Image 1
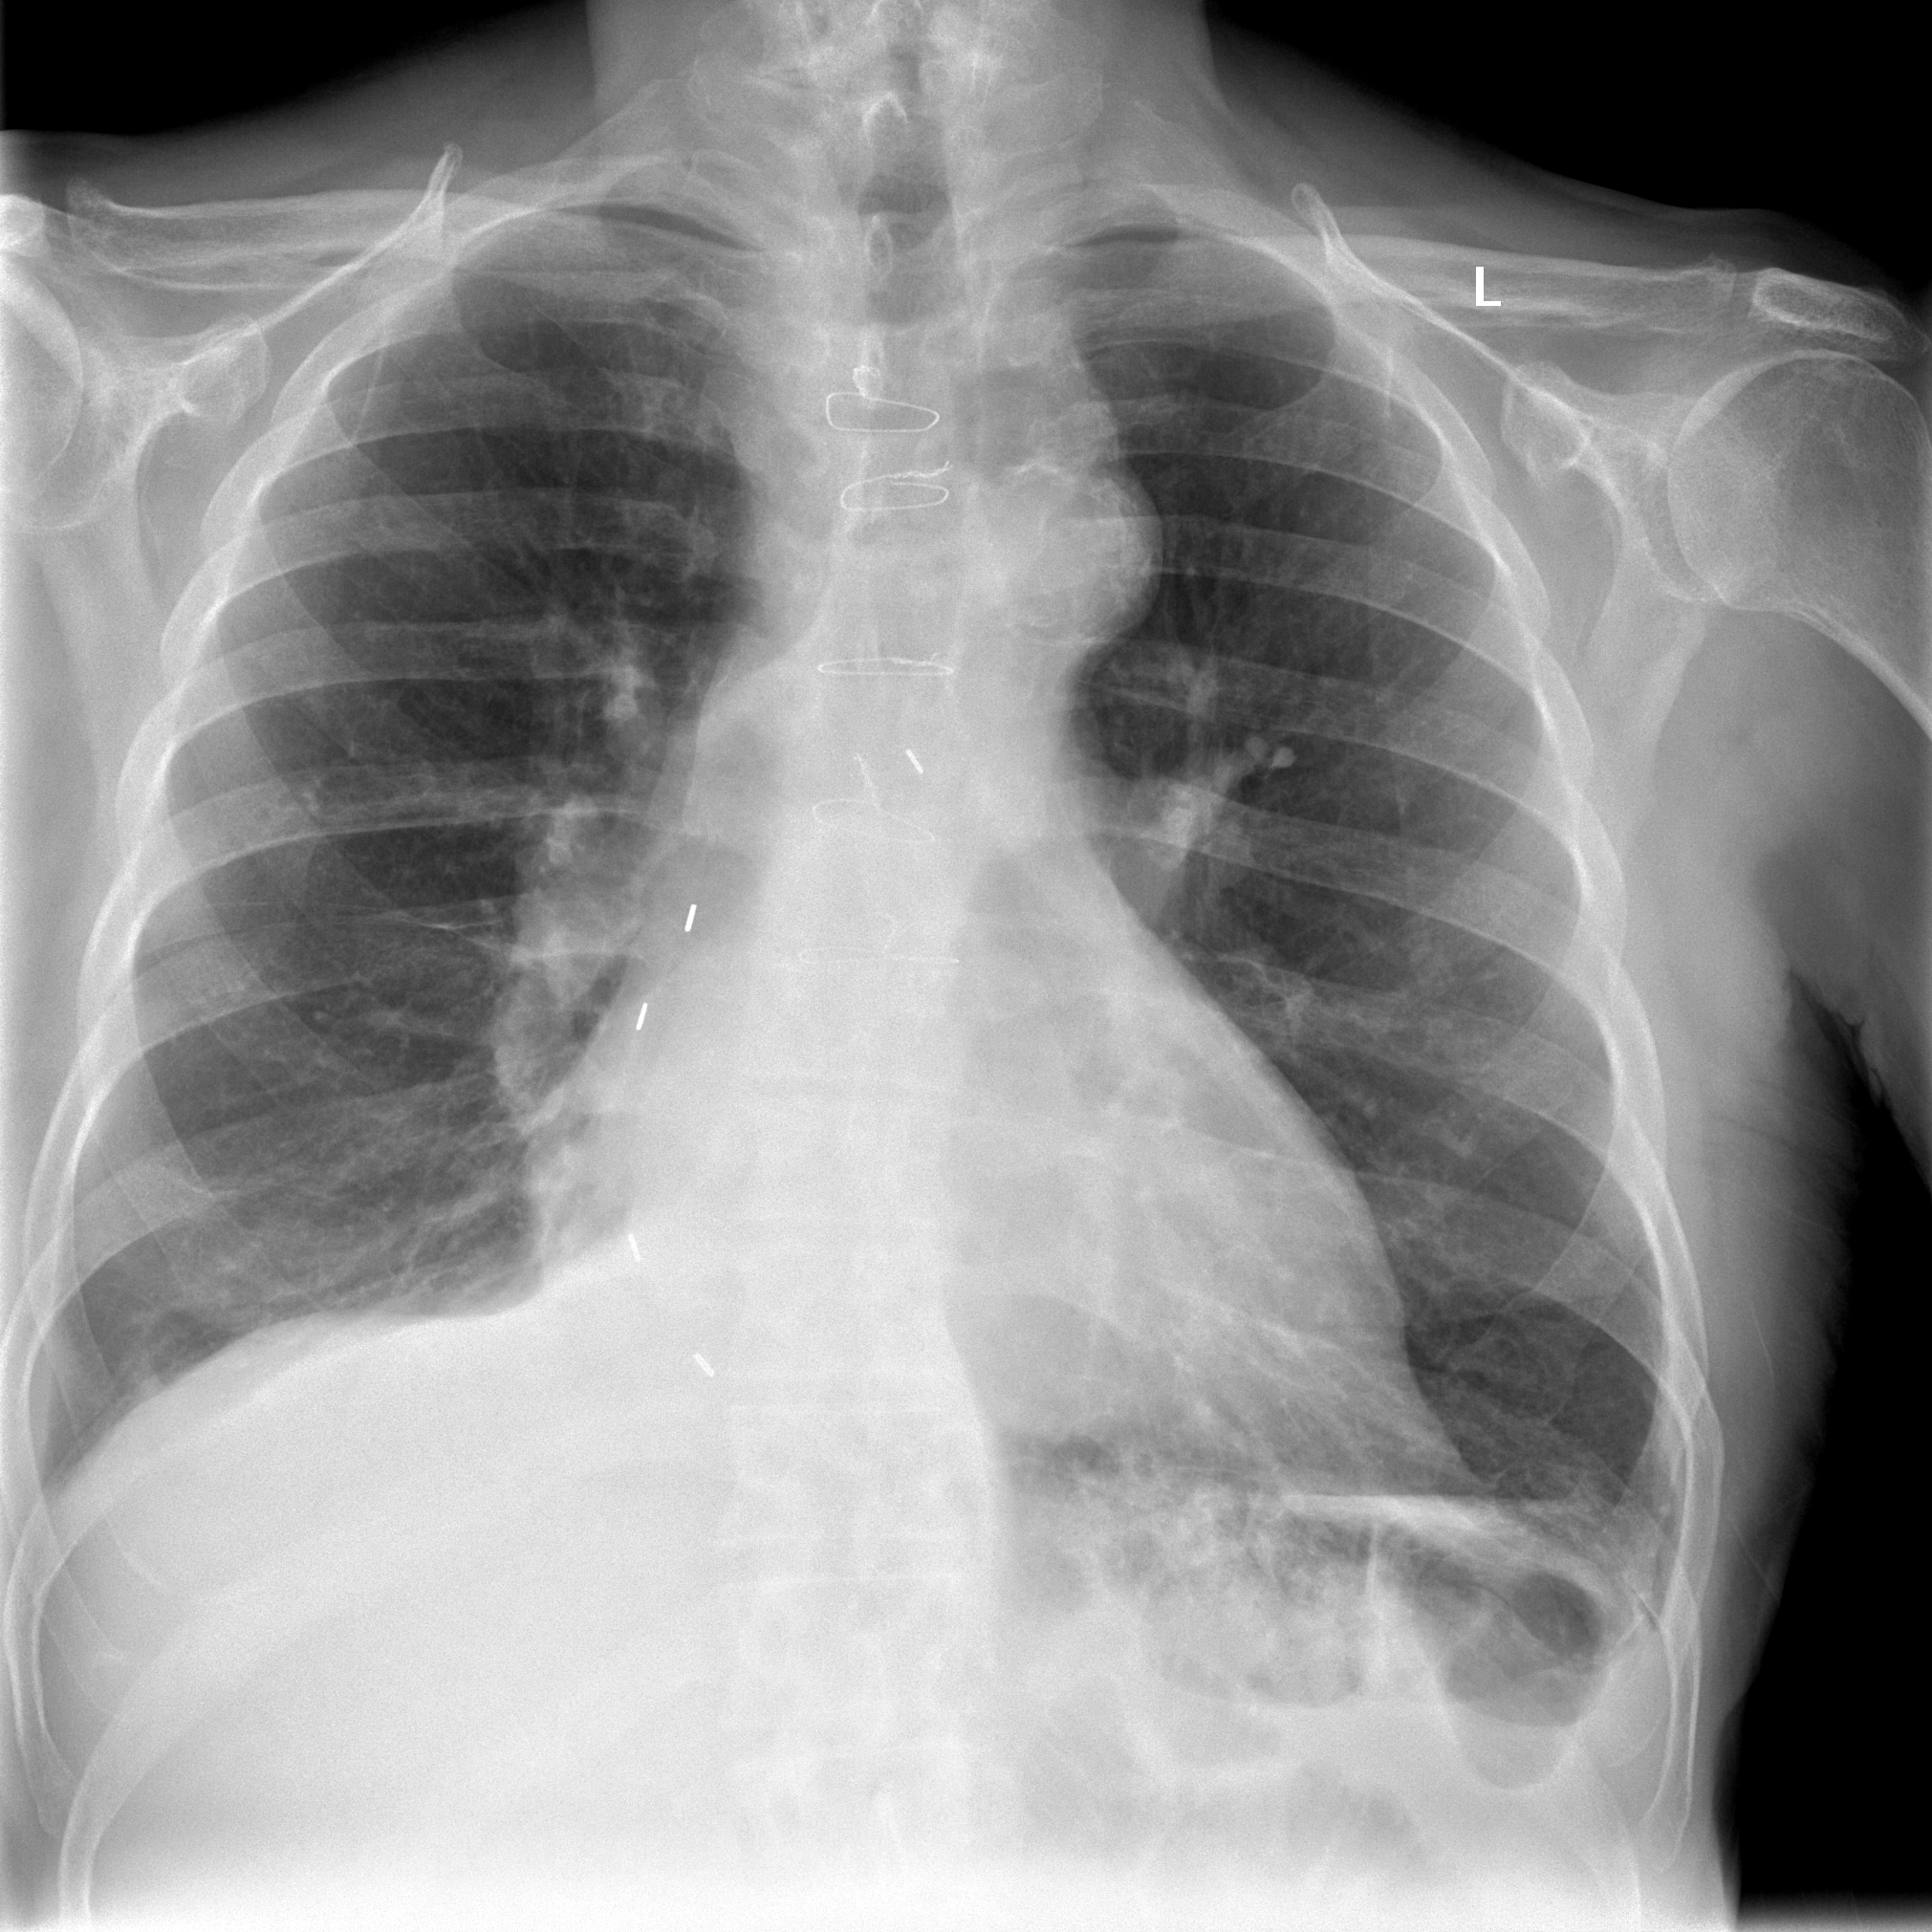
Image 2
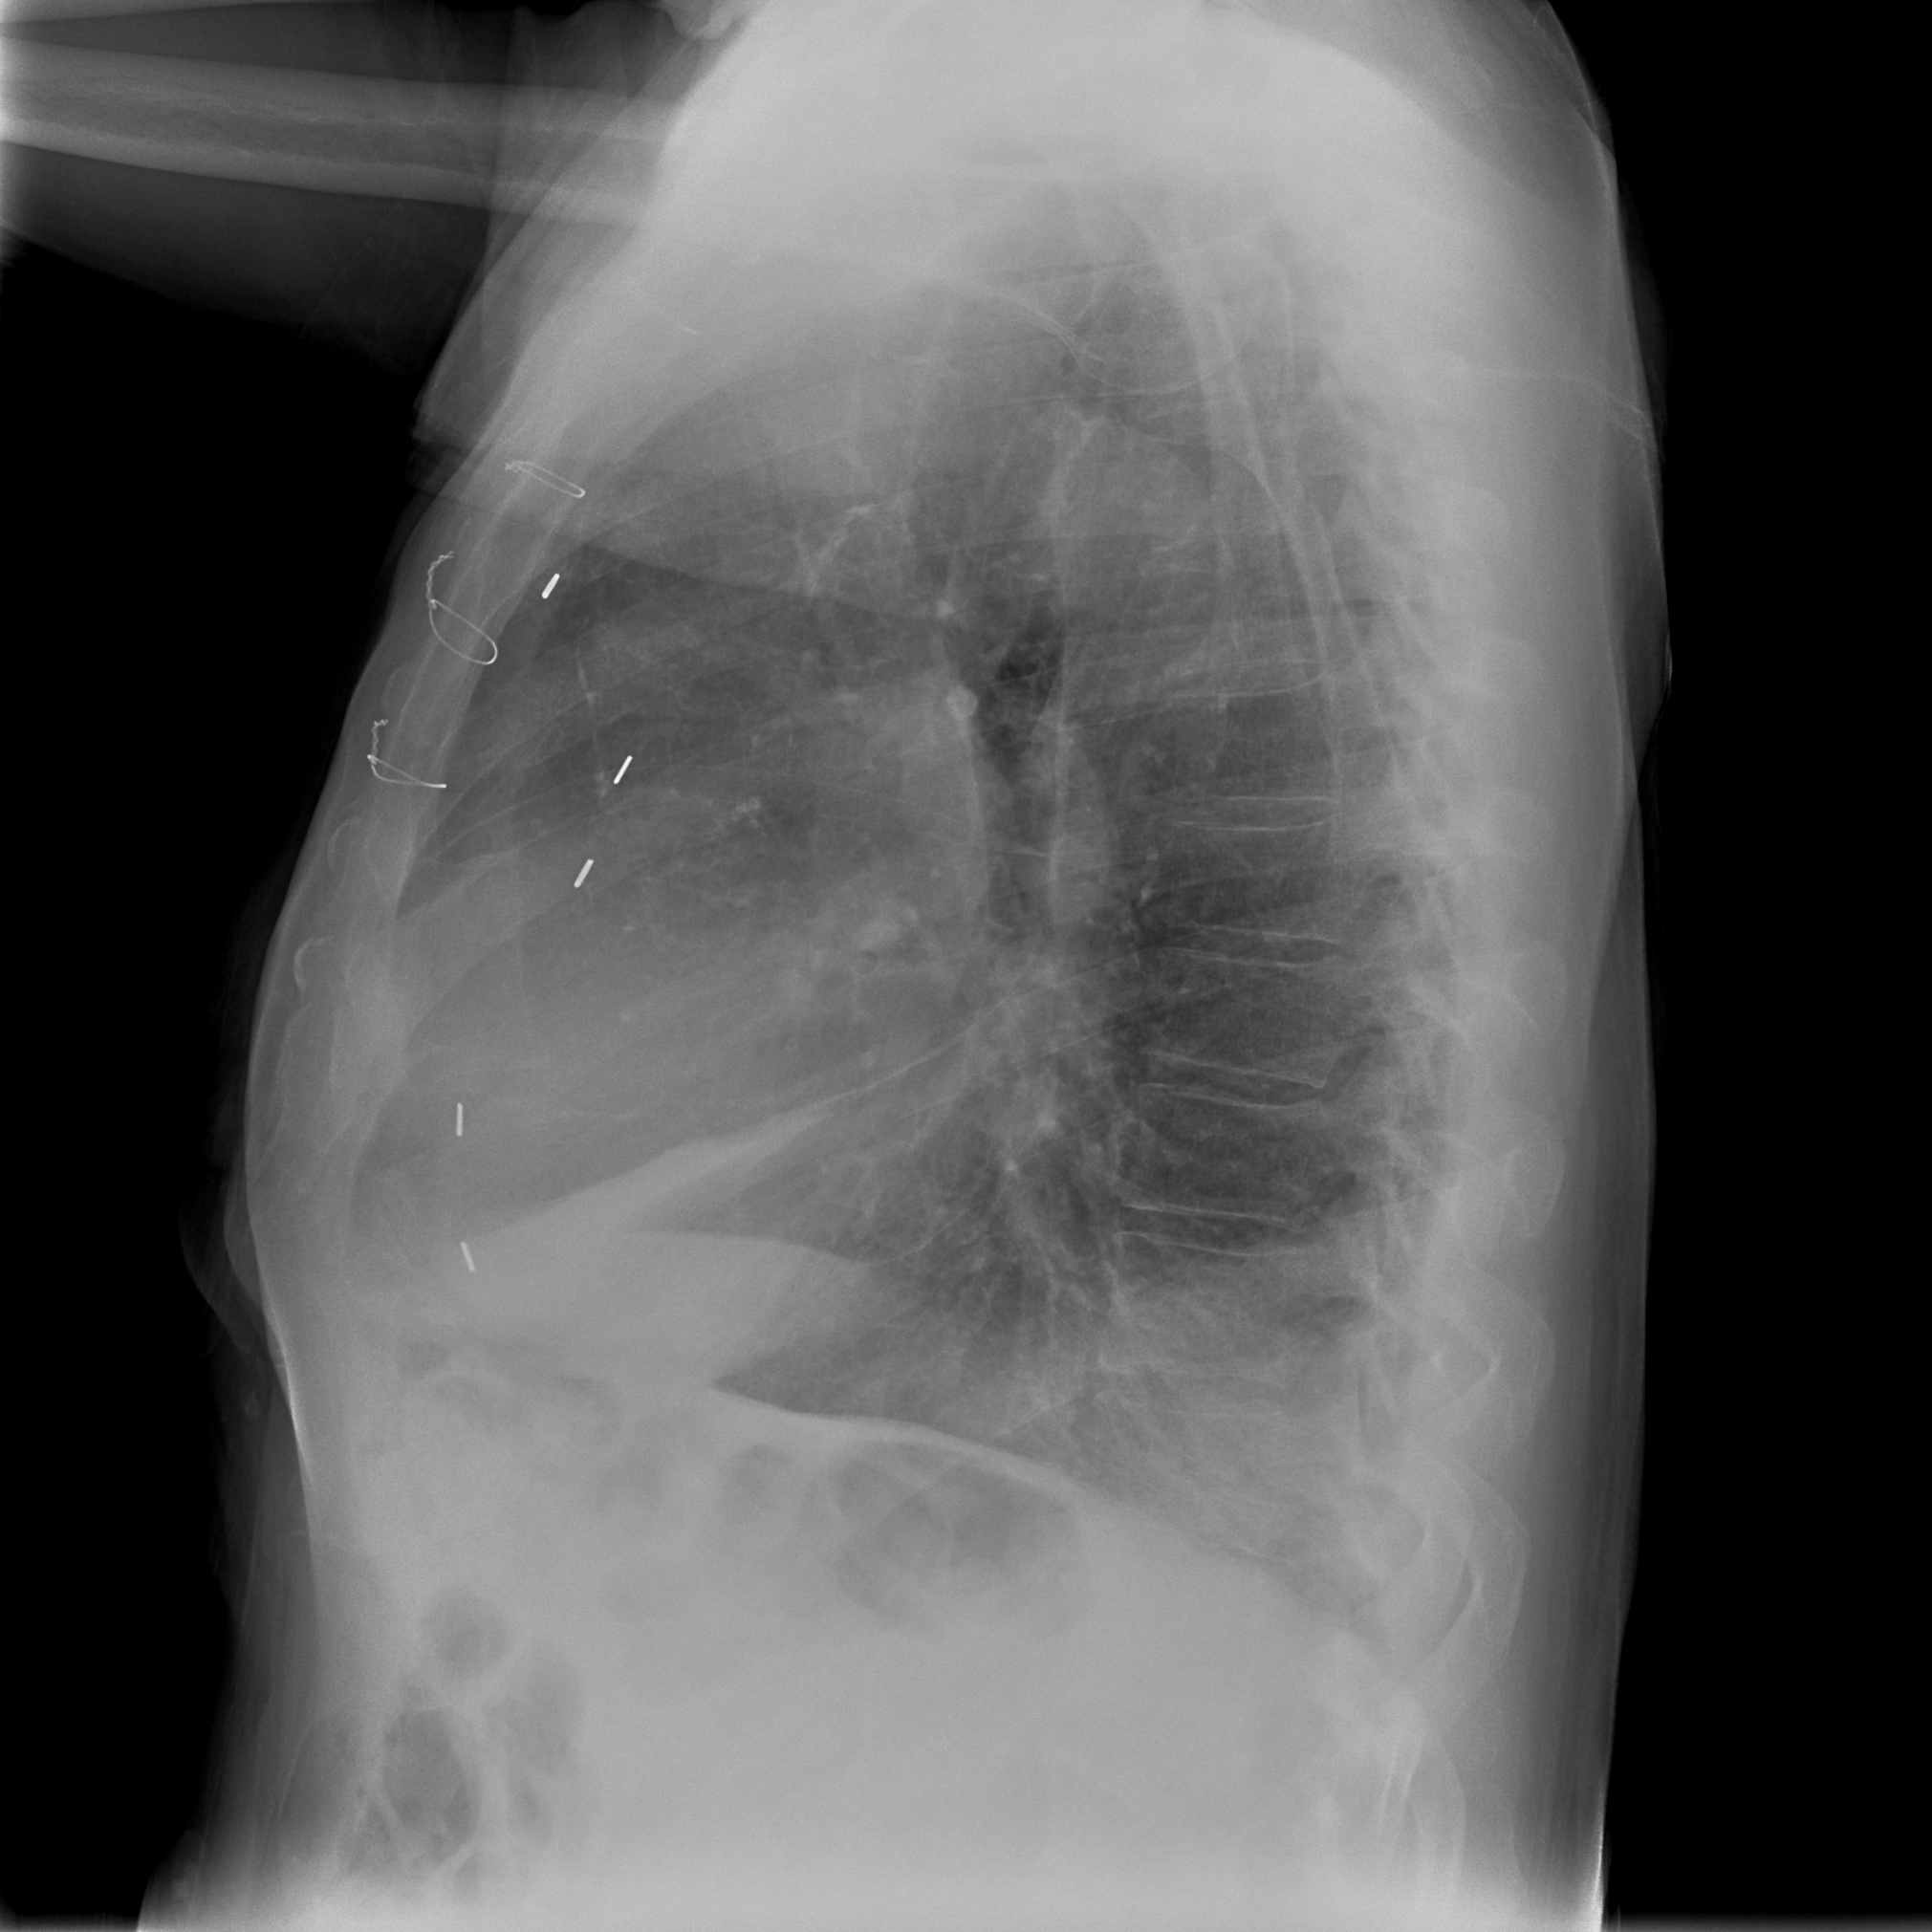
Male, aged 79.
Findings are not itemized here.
Chest radiographs from one examination: PA (Image 1), lateral (Image 2).
LABORATORY (SARS-CoV-2, nasopharyngeal swab):
Positive (virus detected).
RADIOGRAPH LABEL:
No apparent lung finding recorded.